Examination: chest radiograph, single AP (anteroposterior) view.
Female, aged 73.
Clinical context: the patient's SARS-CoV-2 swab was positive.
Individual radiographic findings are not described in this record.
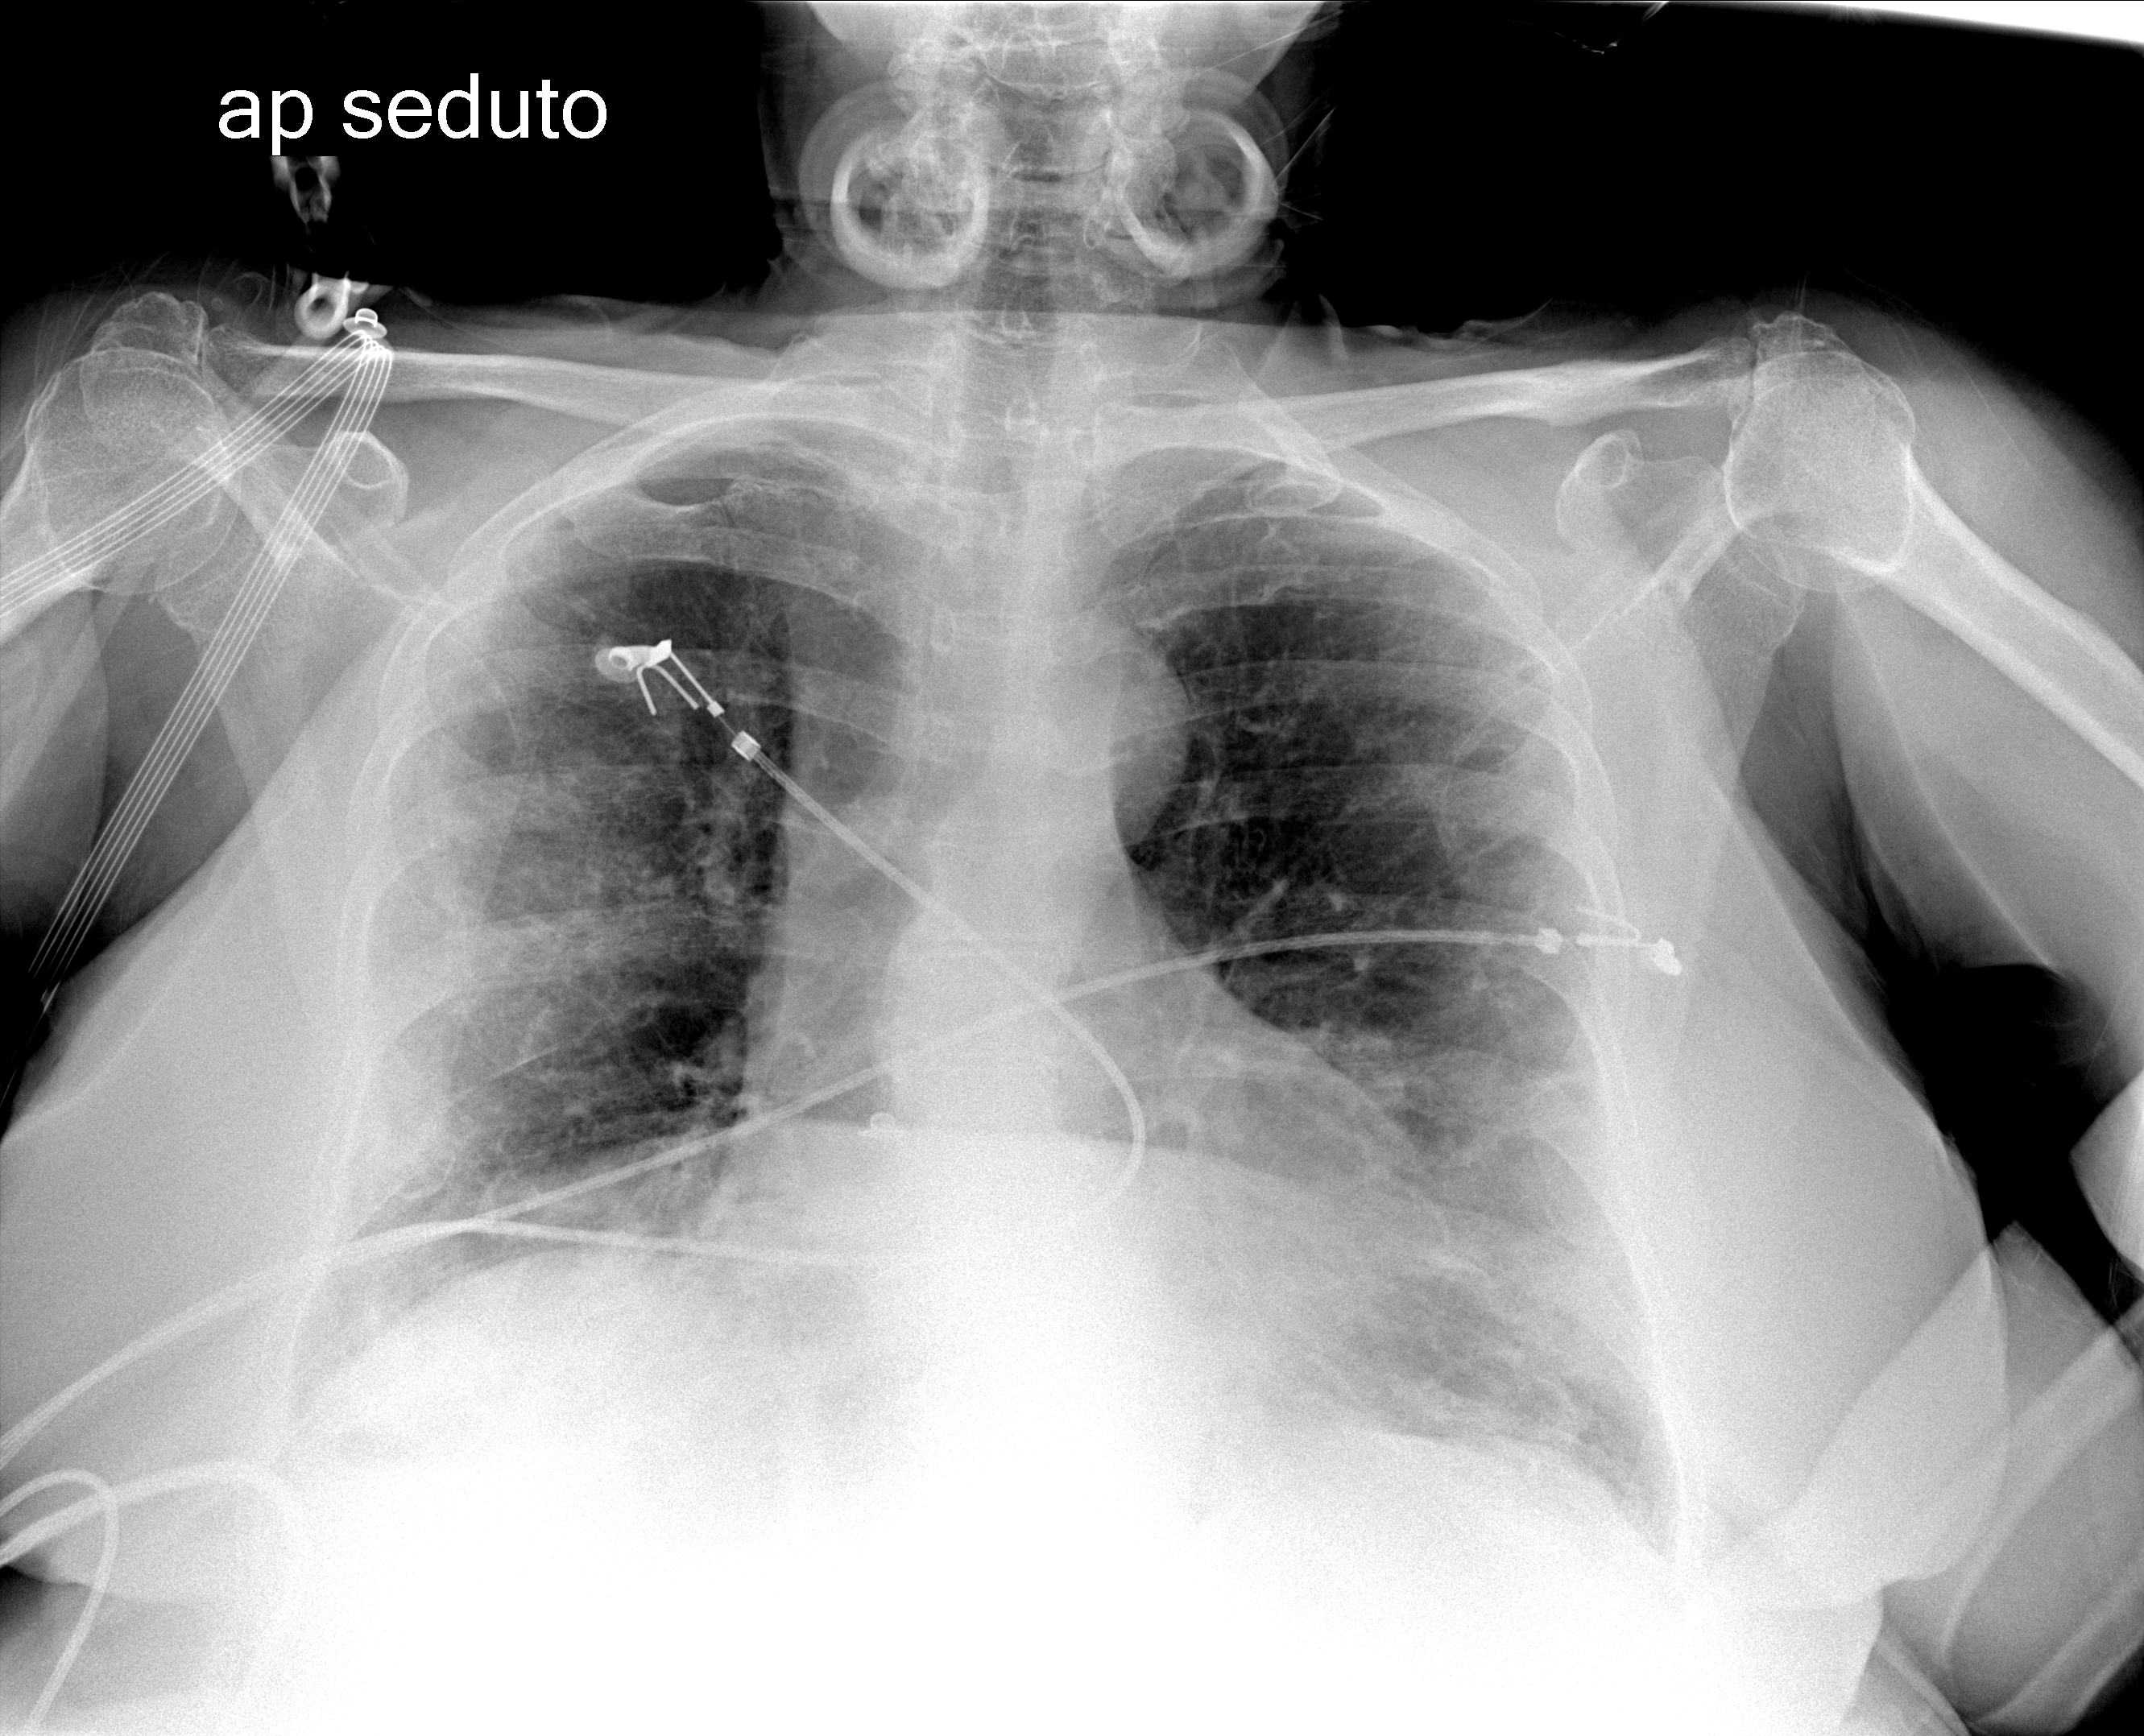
Radiologists classed the examination as showing a radiological finding.